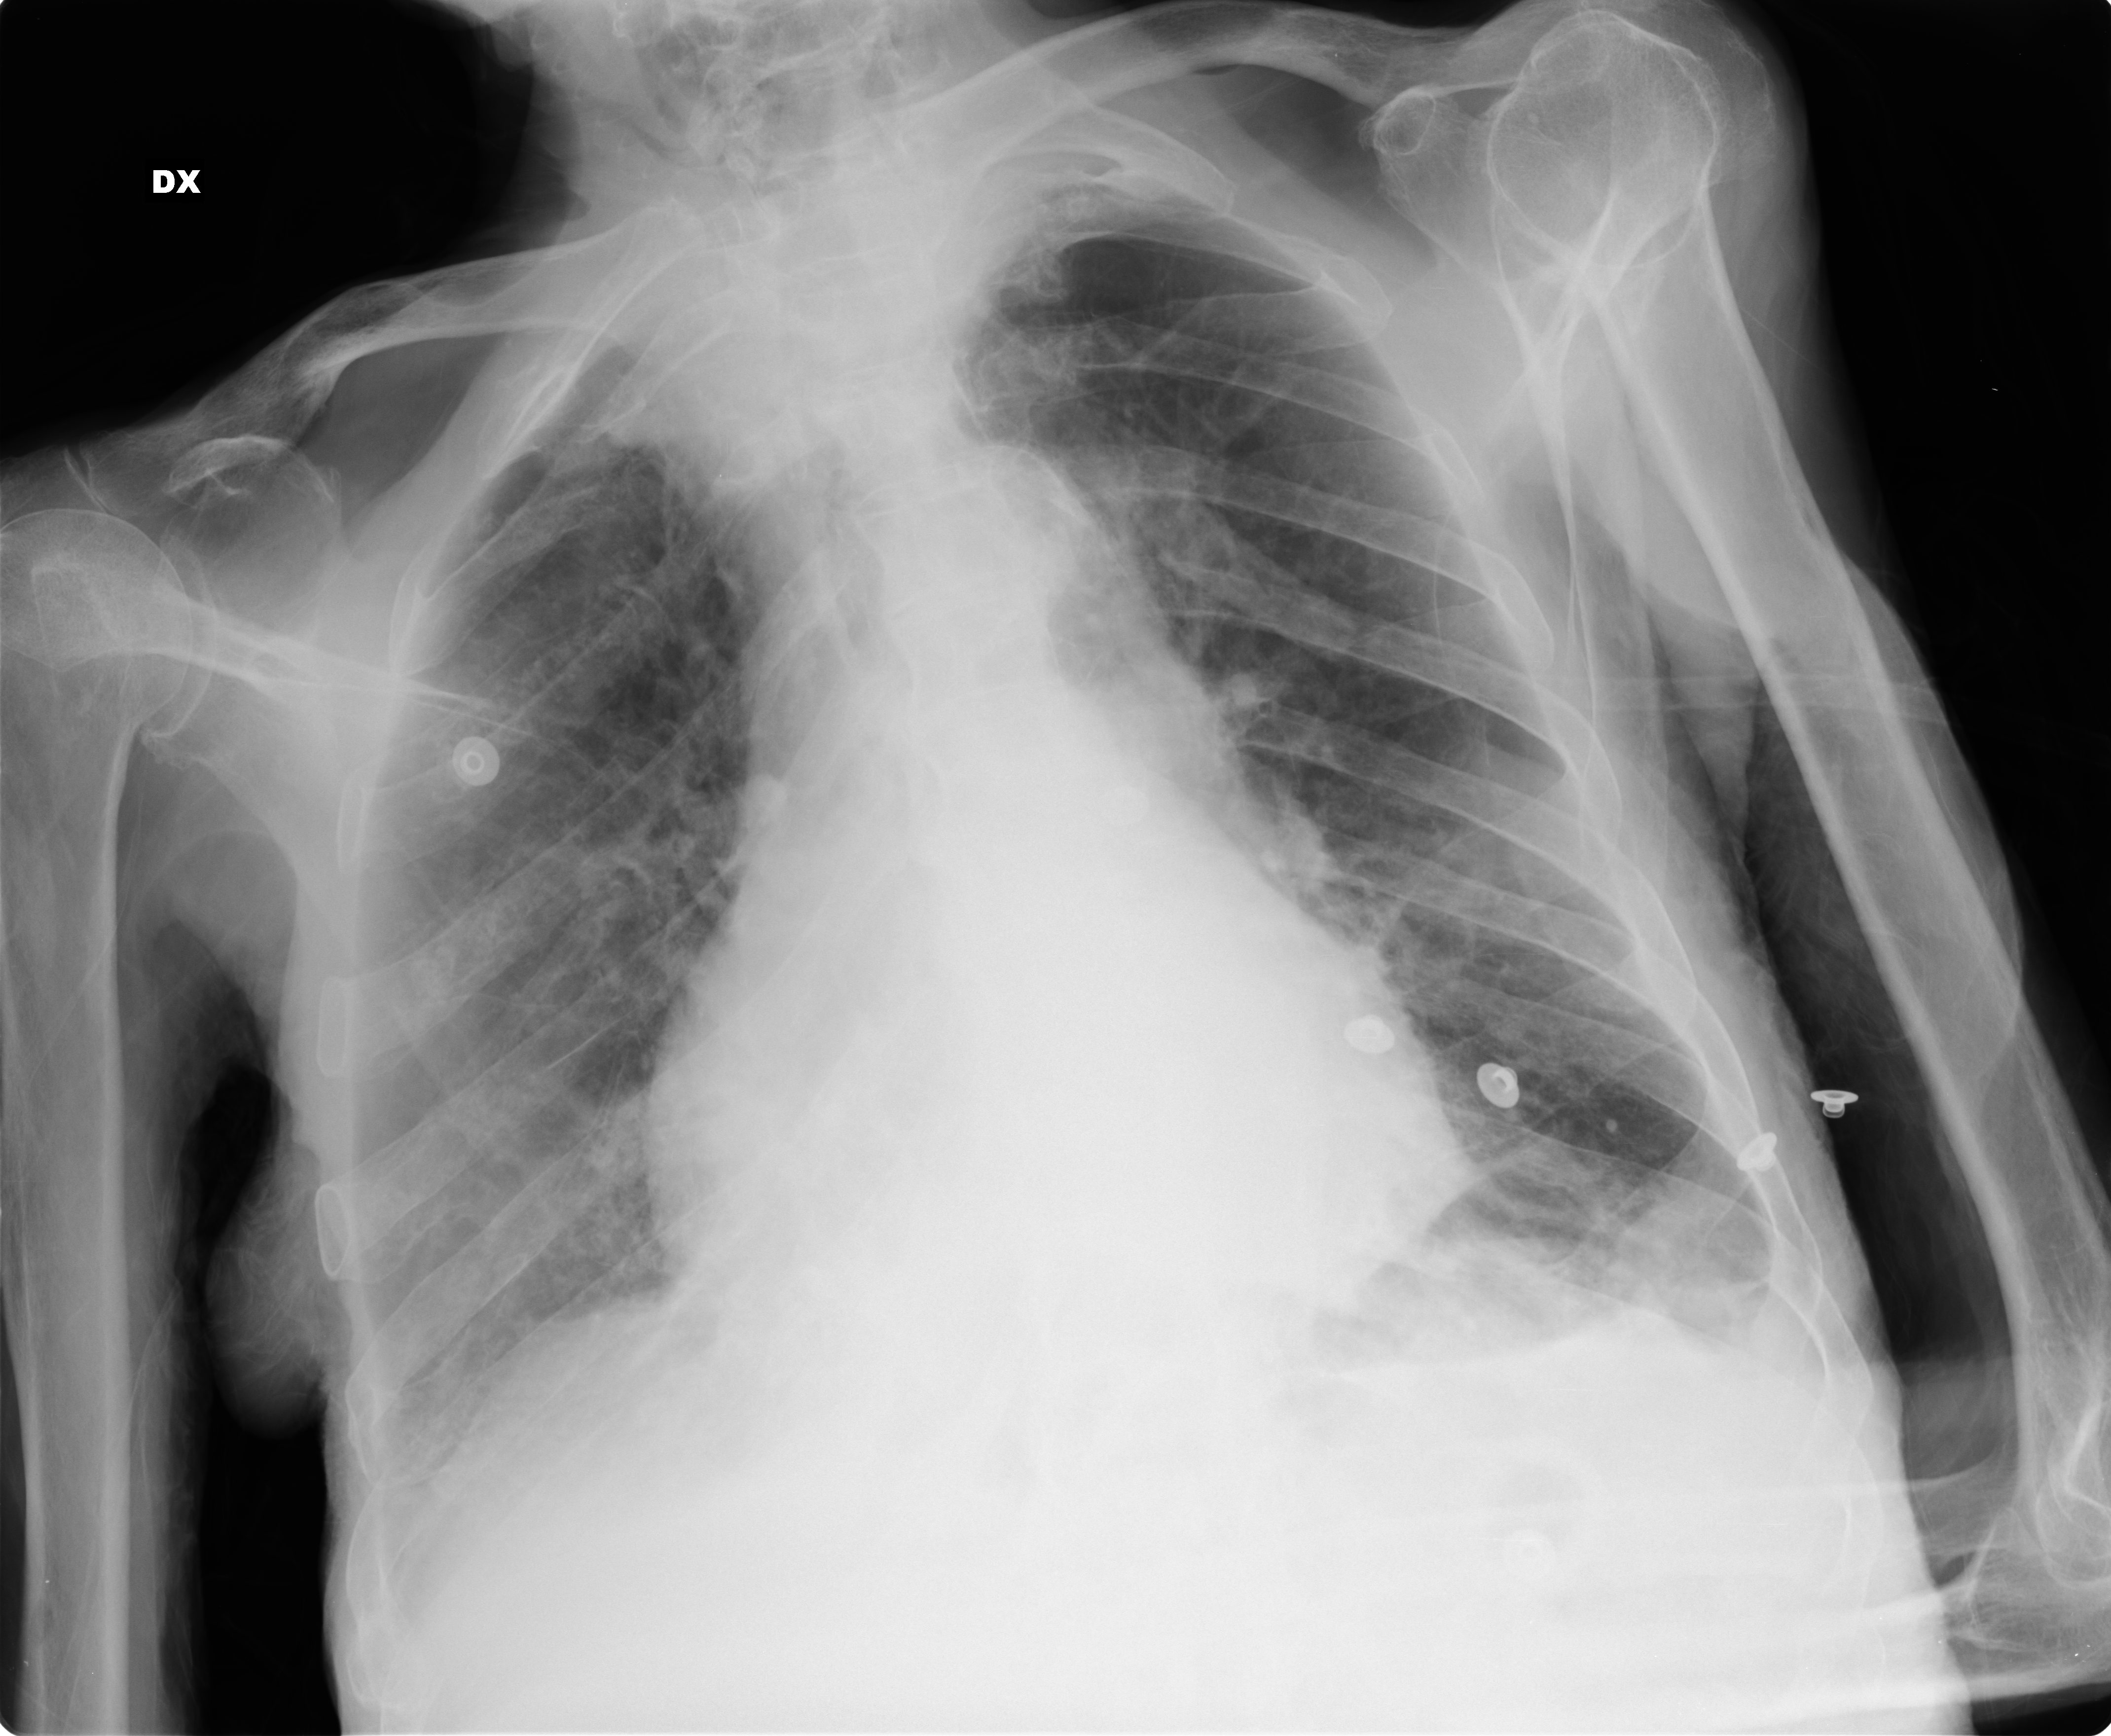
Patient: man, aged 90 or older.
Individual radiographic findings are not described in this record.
Examination: chest radiograph.
The patient tested positive for COVID-19 on a nasopharyngeal swab.
Radiologists classed the examination as showing a radiological finding.